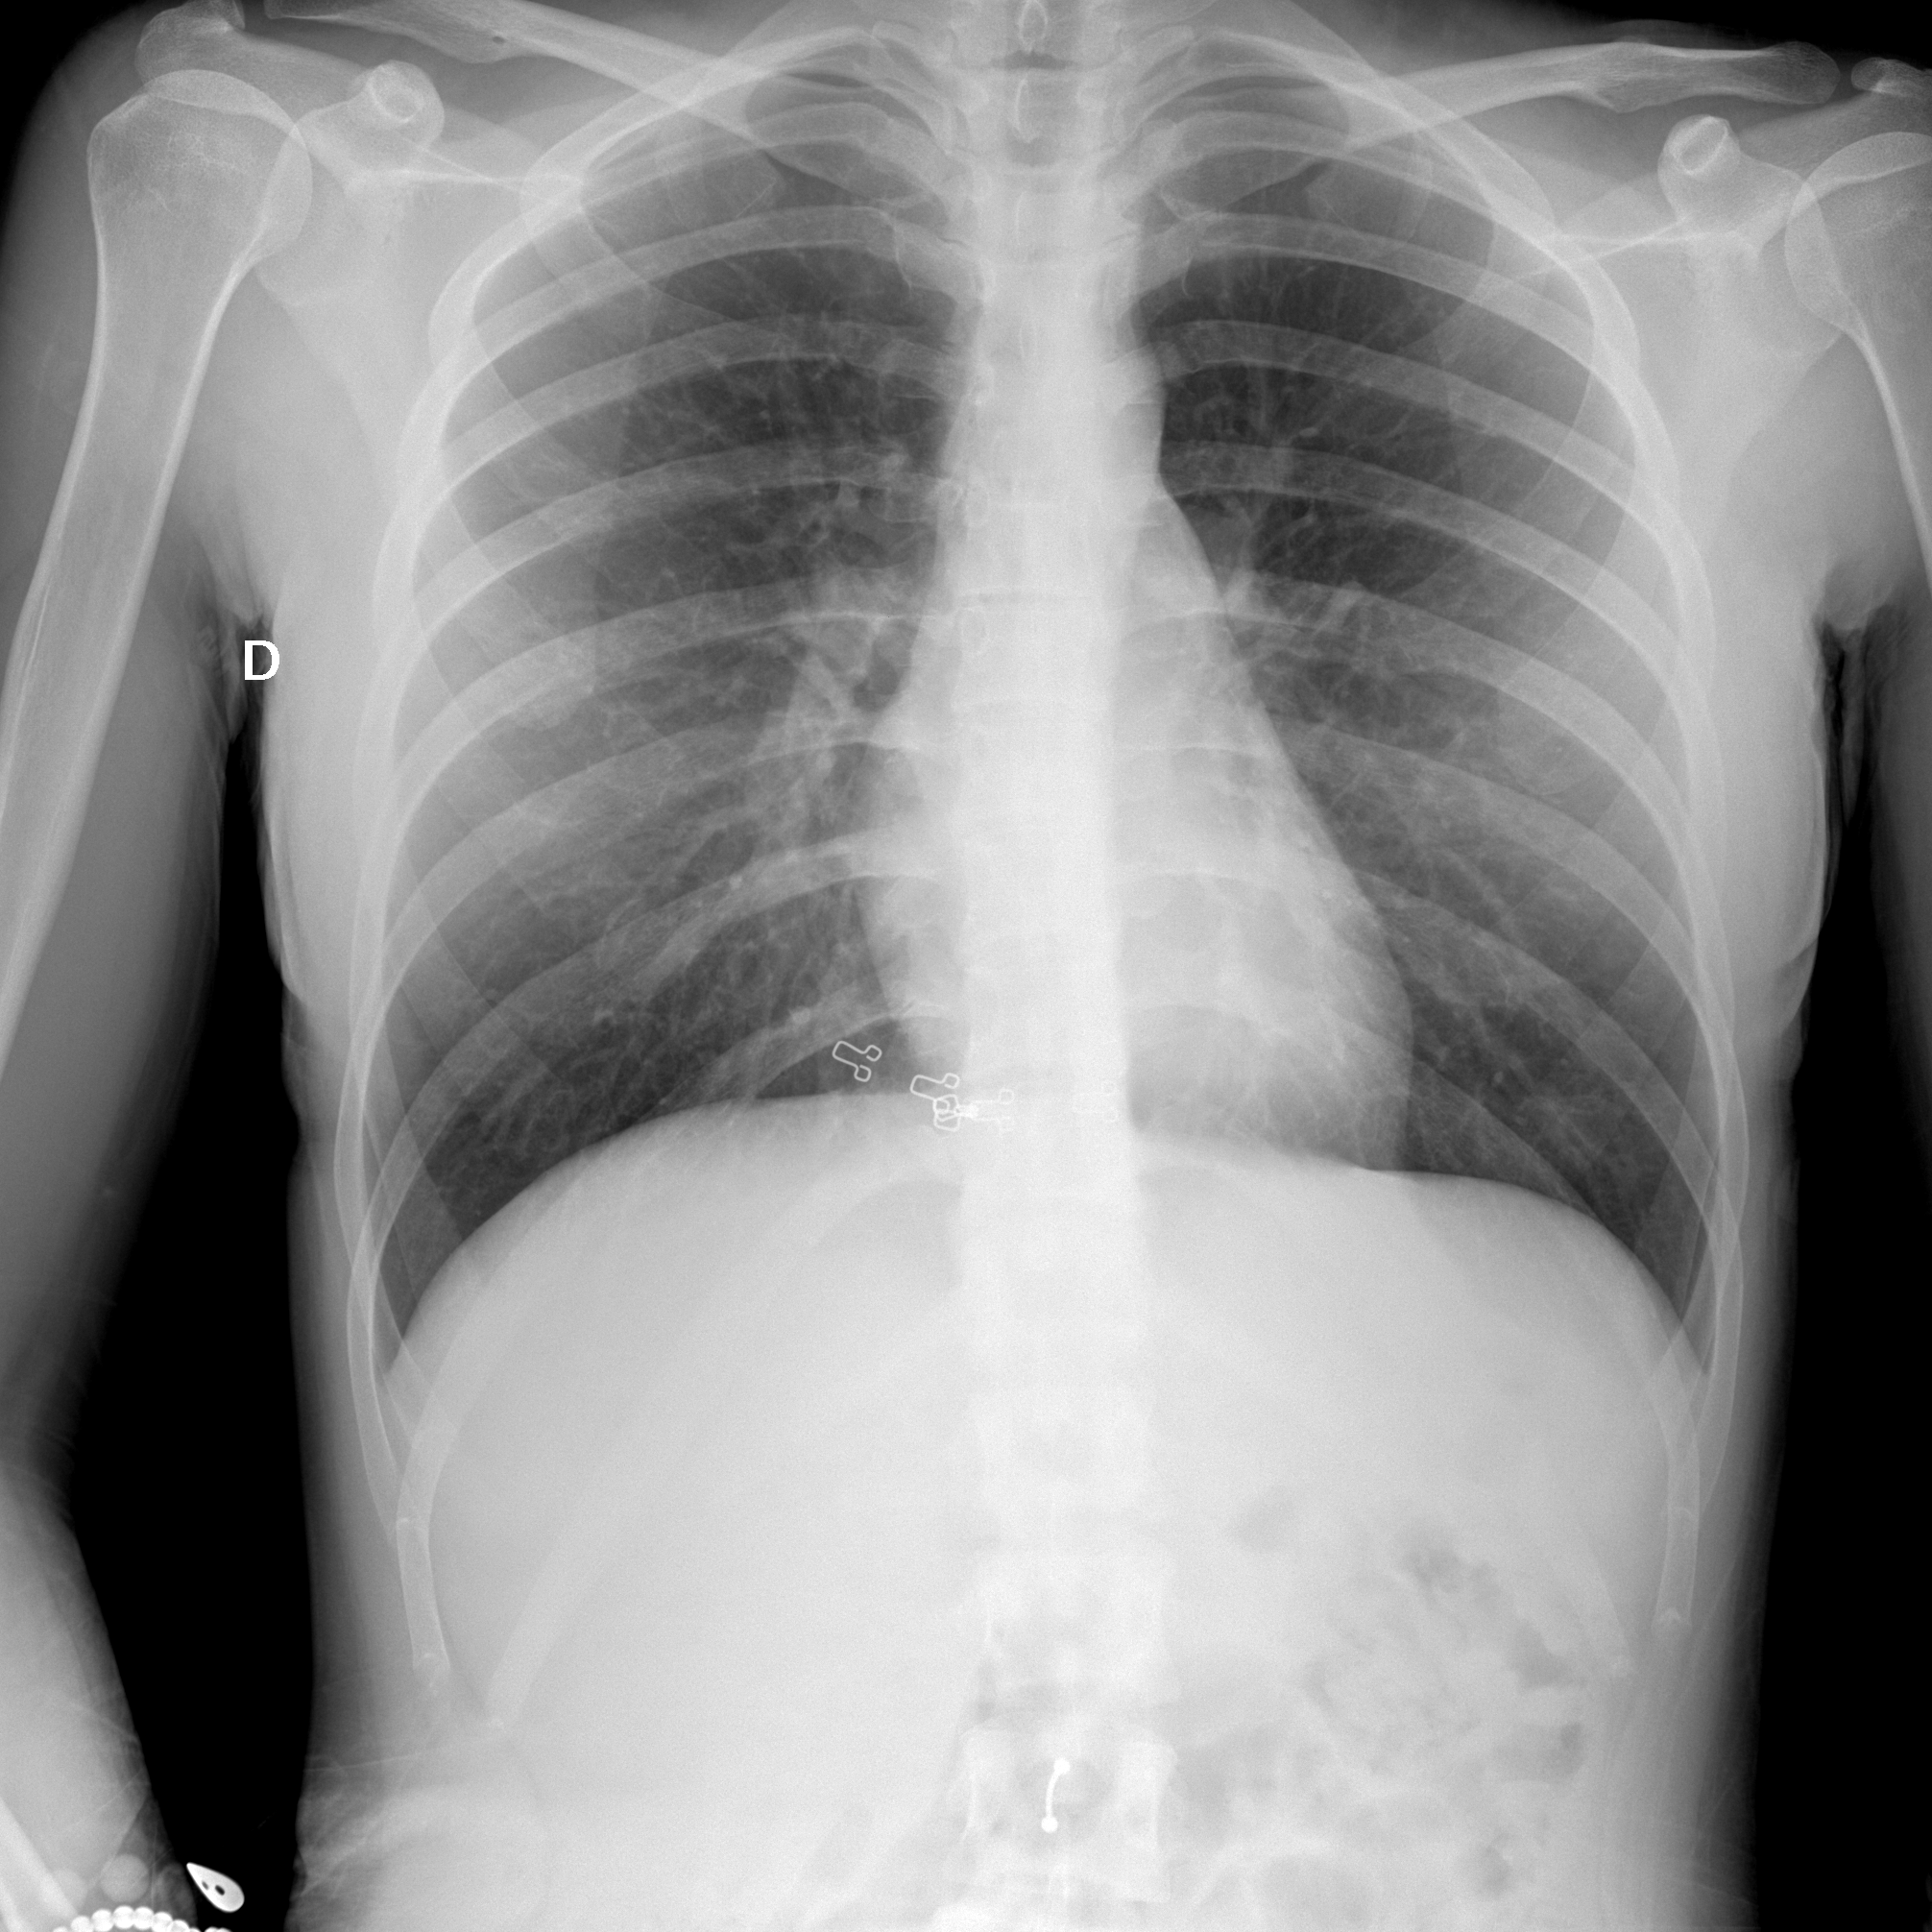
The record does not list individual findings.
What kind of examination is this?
Chest radiograph.
The nasopharyngeal swab was negative for SARS-CoV-2.
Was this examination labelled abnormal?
No. The examination was labelled as showing no apparent lung abnormality.